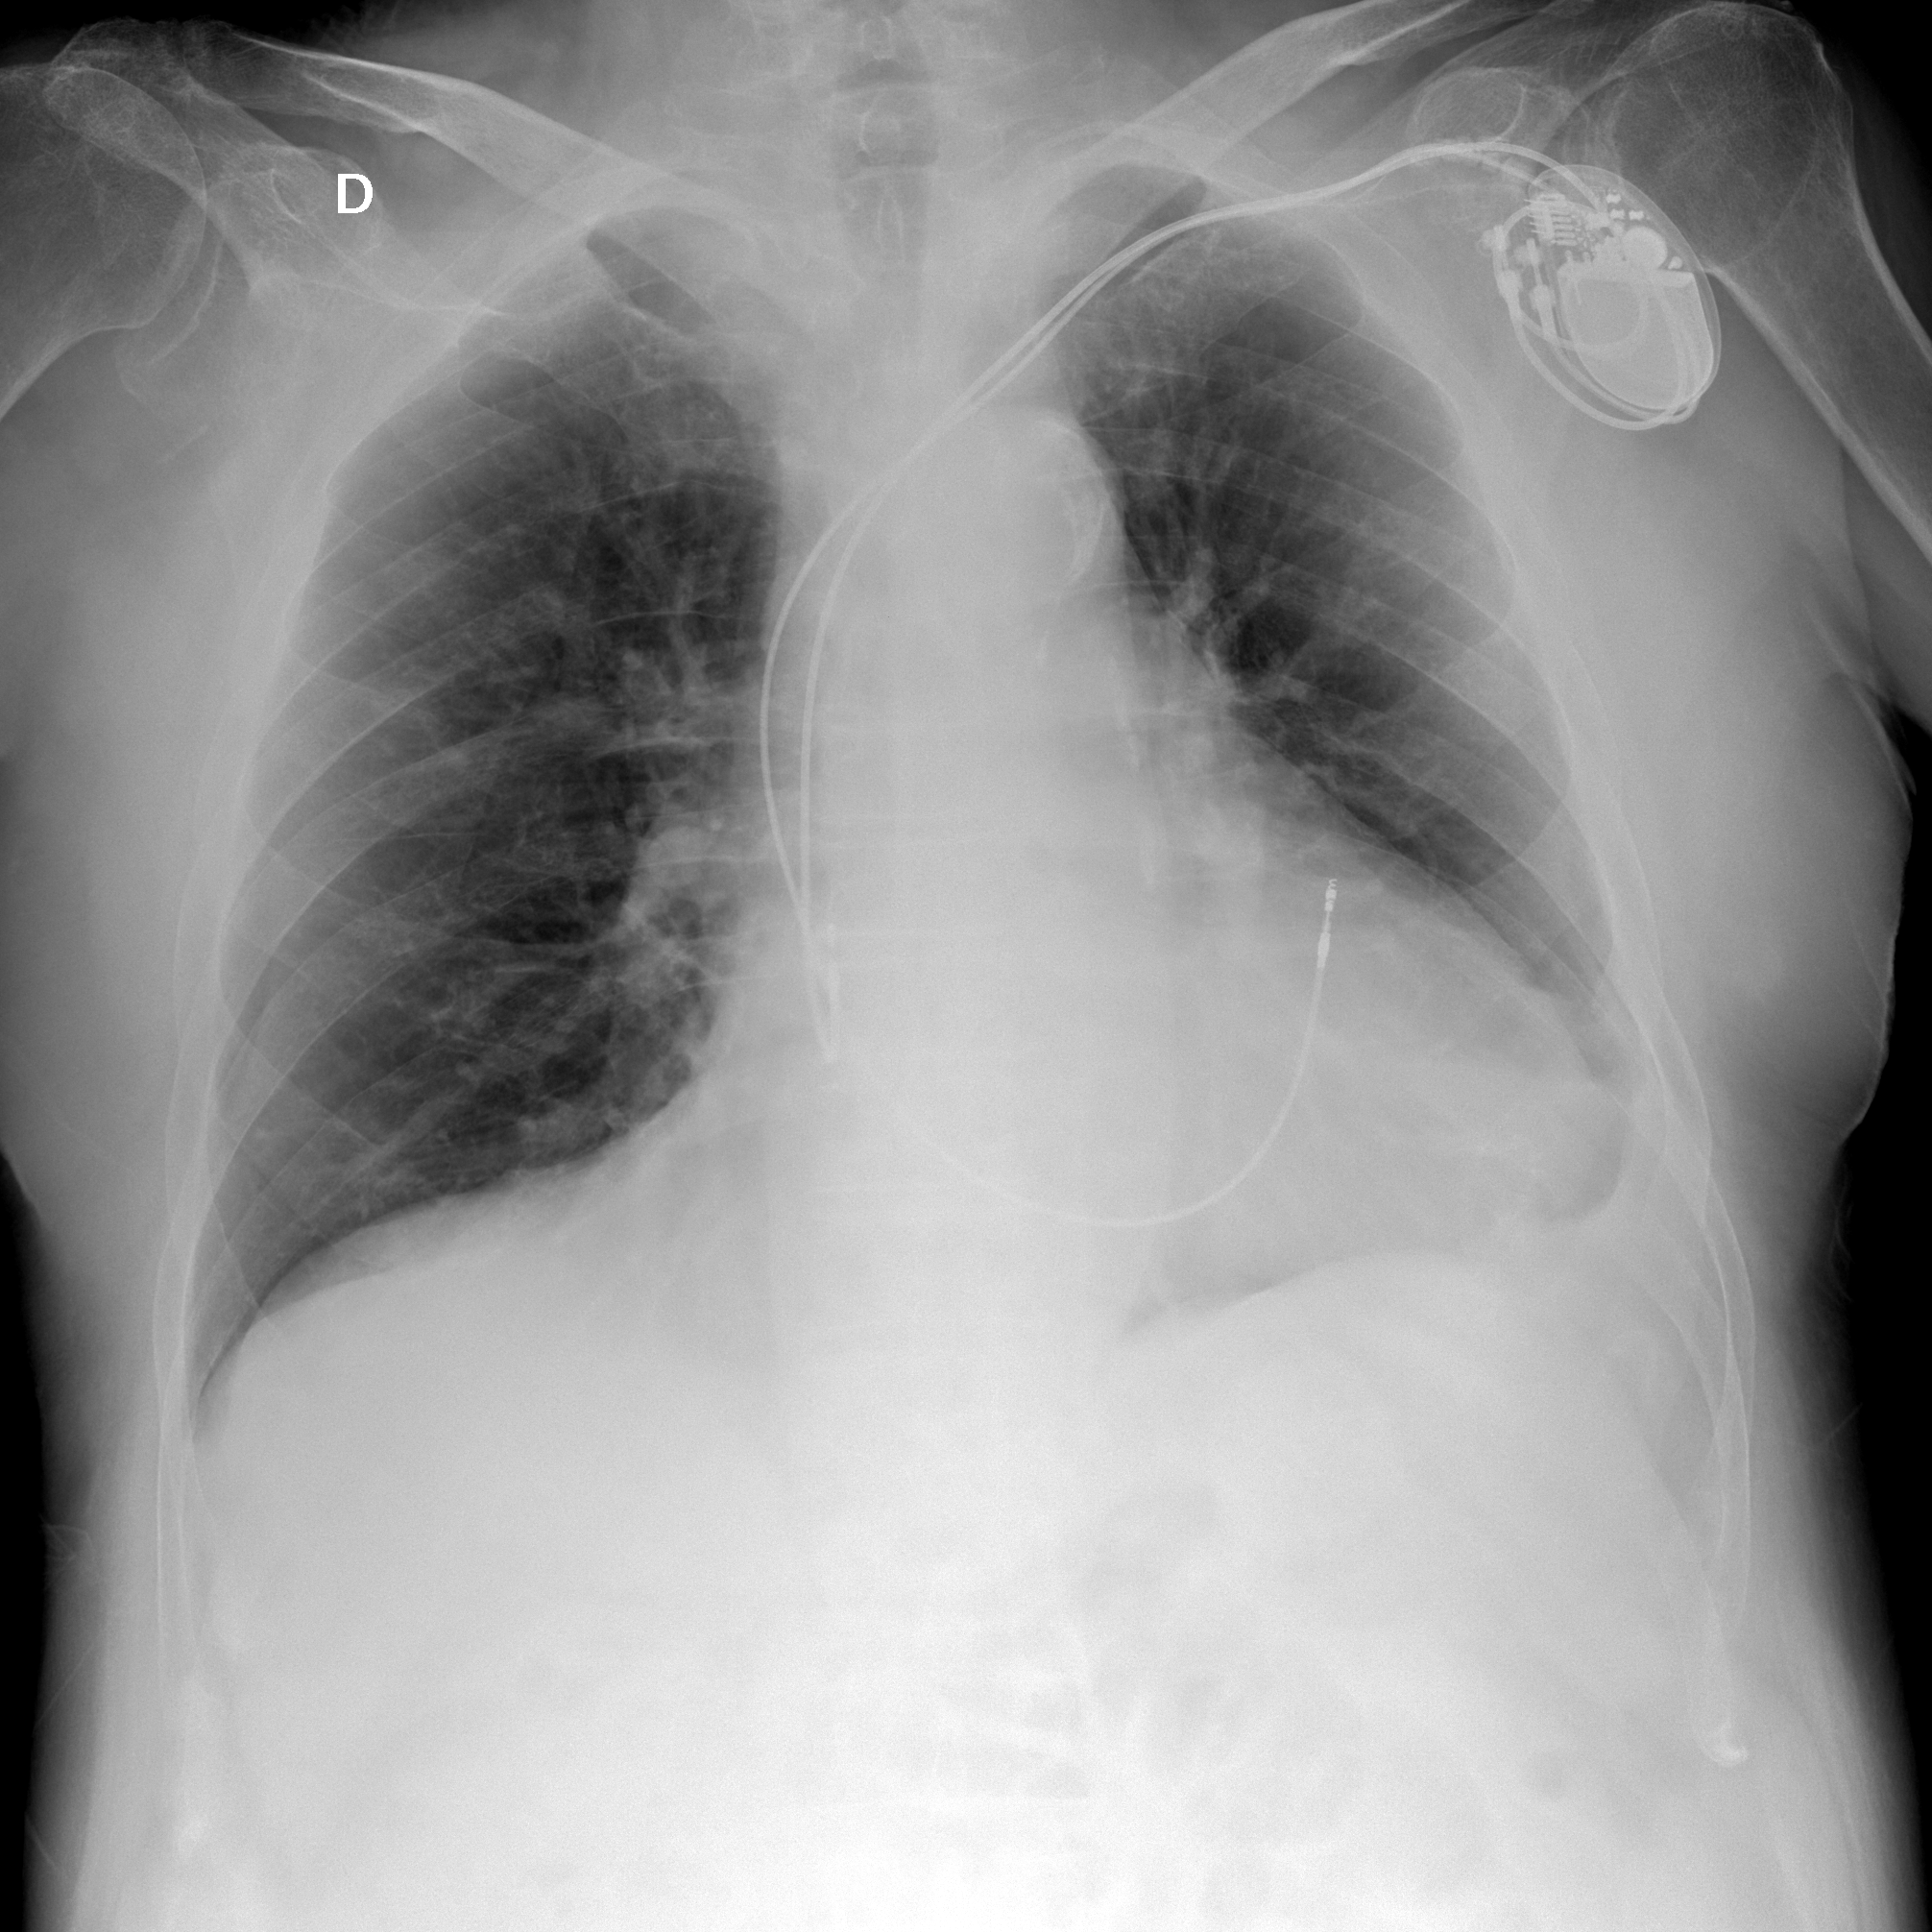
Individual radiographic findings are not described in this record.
Examination: chest X-ray
Projection: AP
COVID-19 swab: positive (virus detected)